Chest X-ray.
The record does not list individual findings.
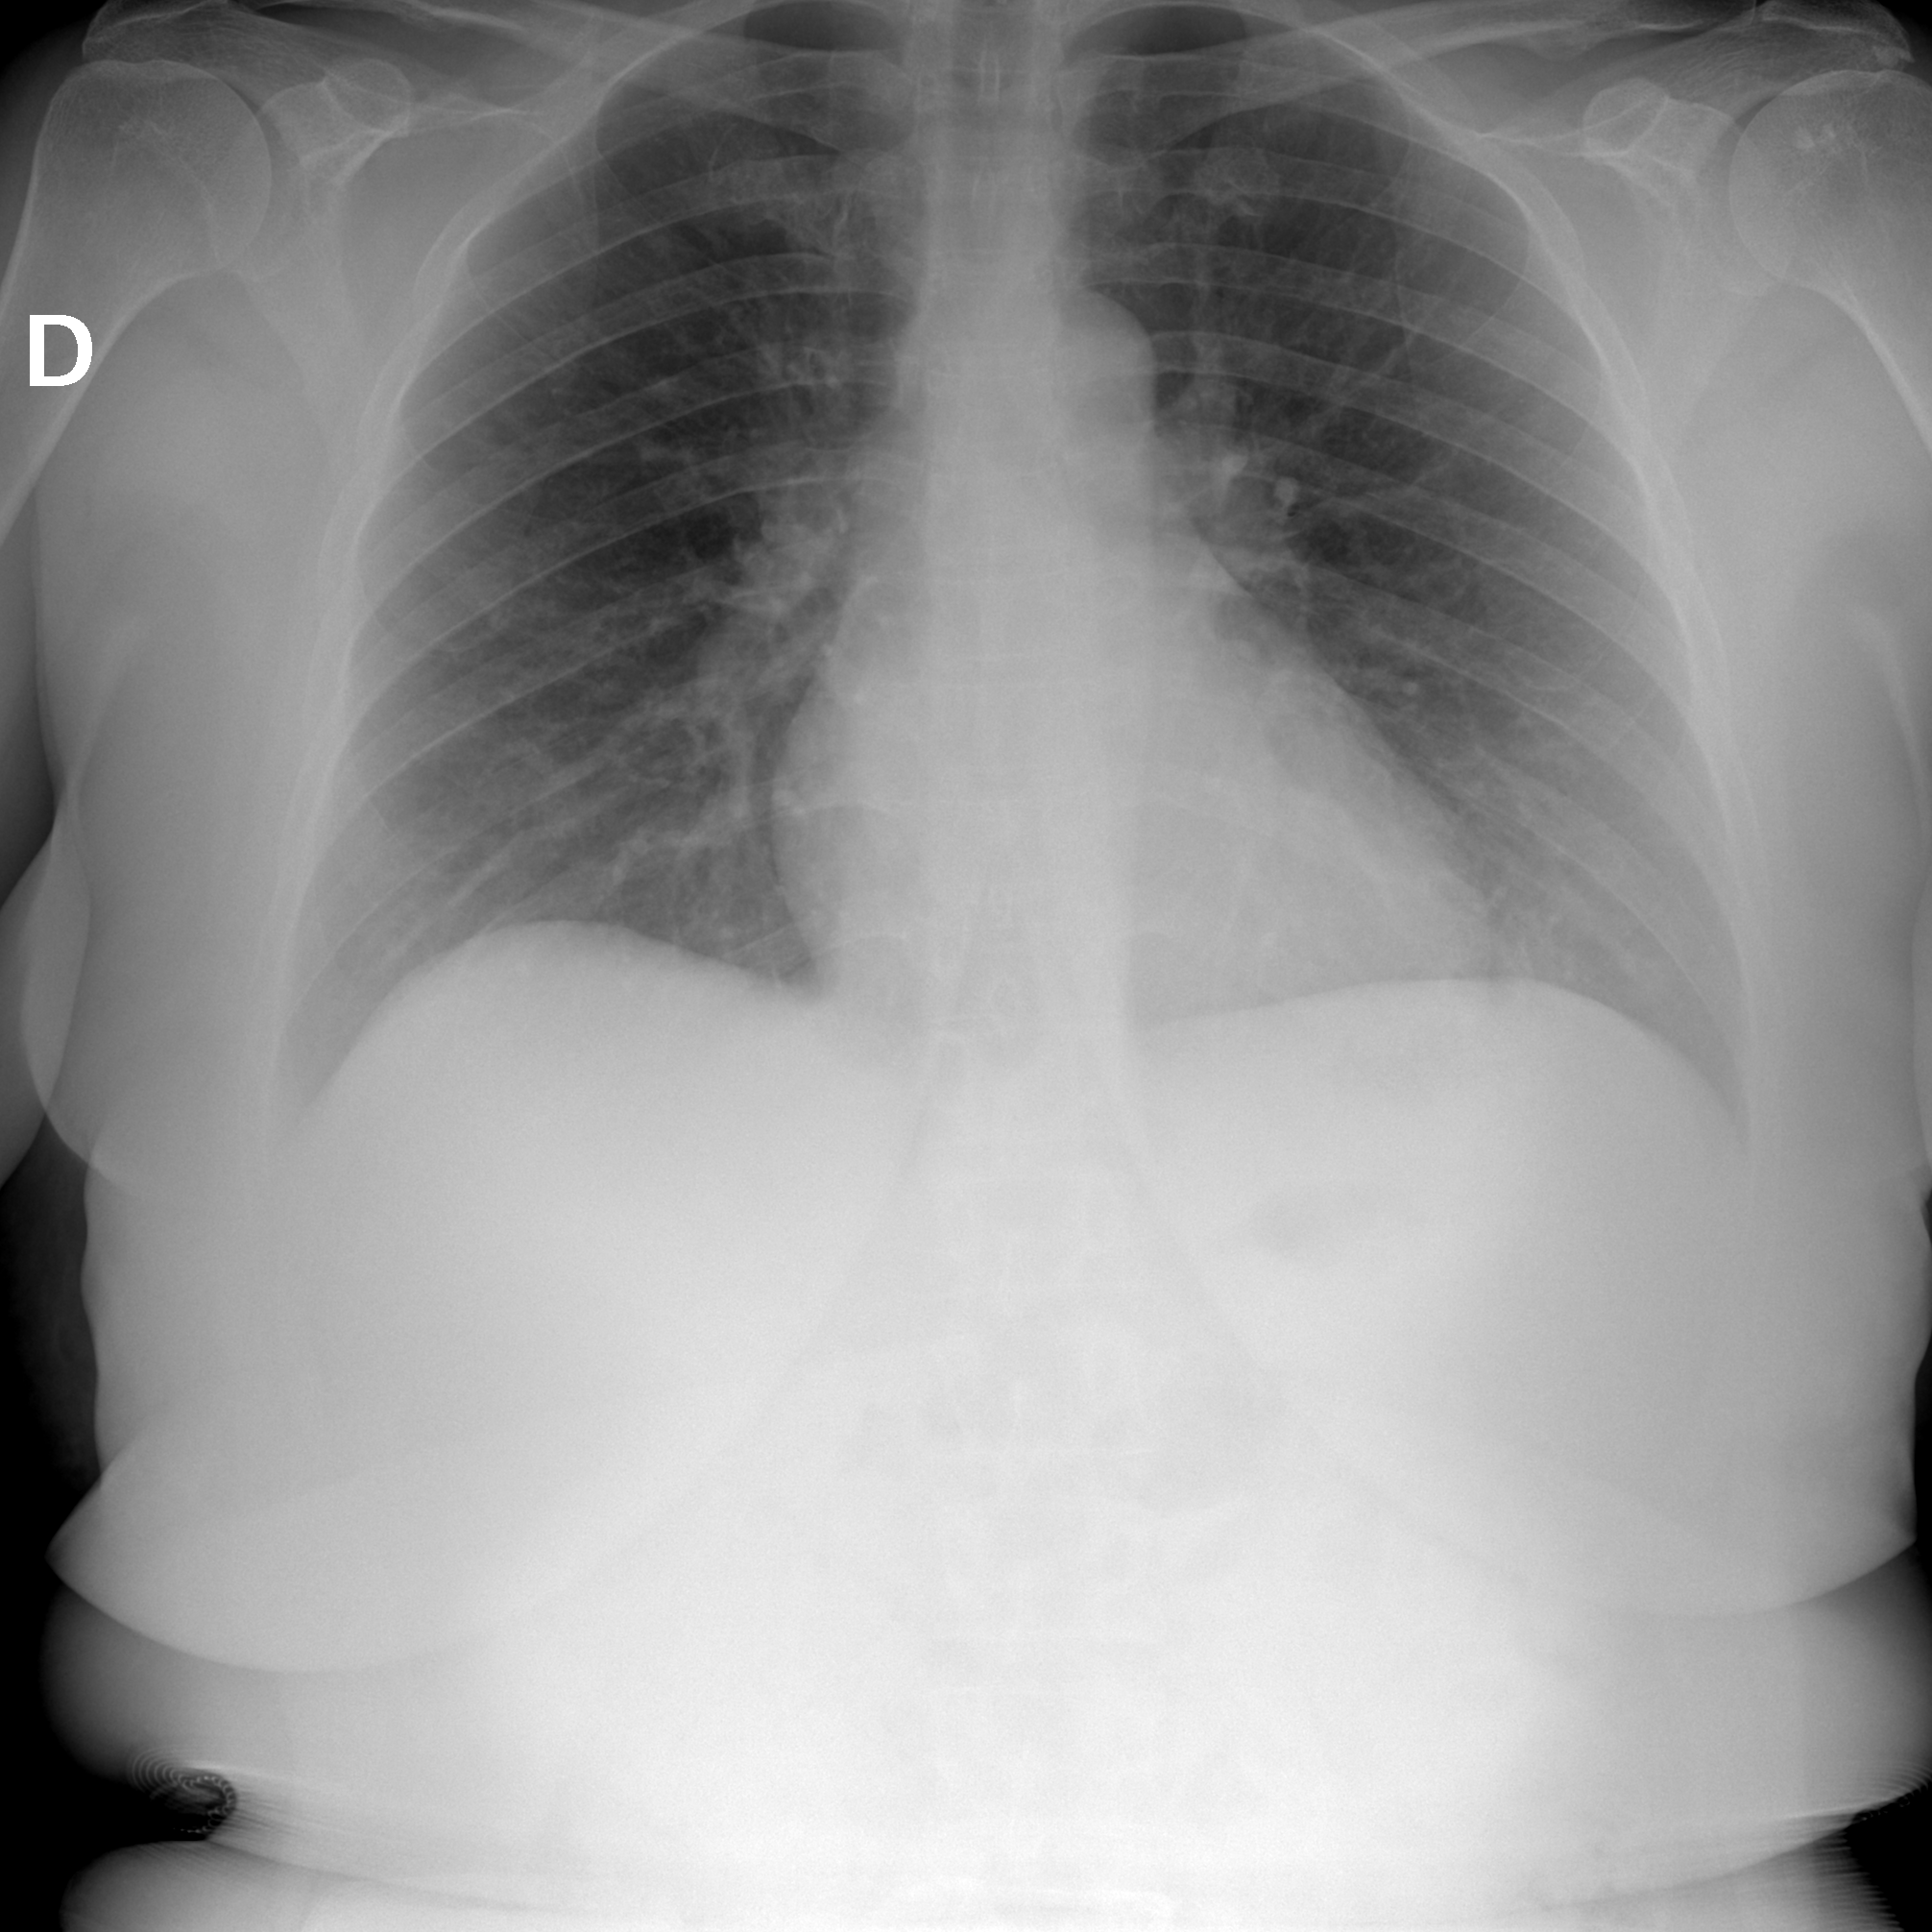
SARS-CoV-2 swab result: positive